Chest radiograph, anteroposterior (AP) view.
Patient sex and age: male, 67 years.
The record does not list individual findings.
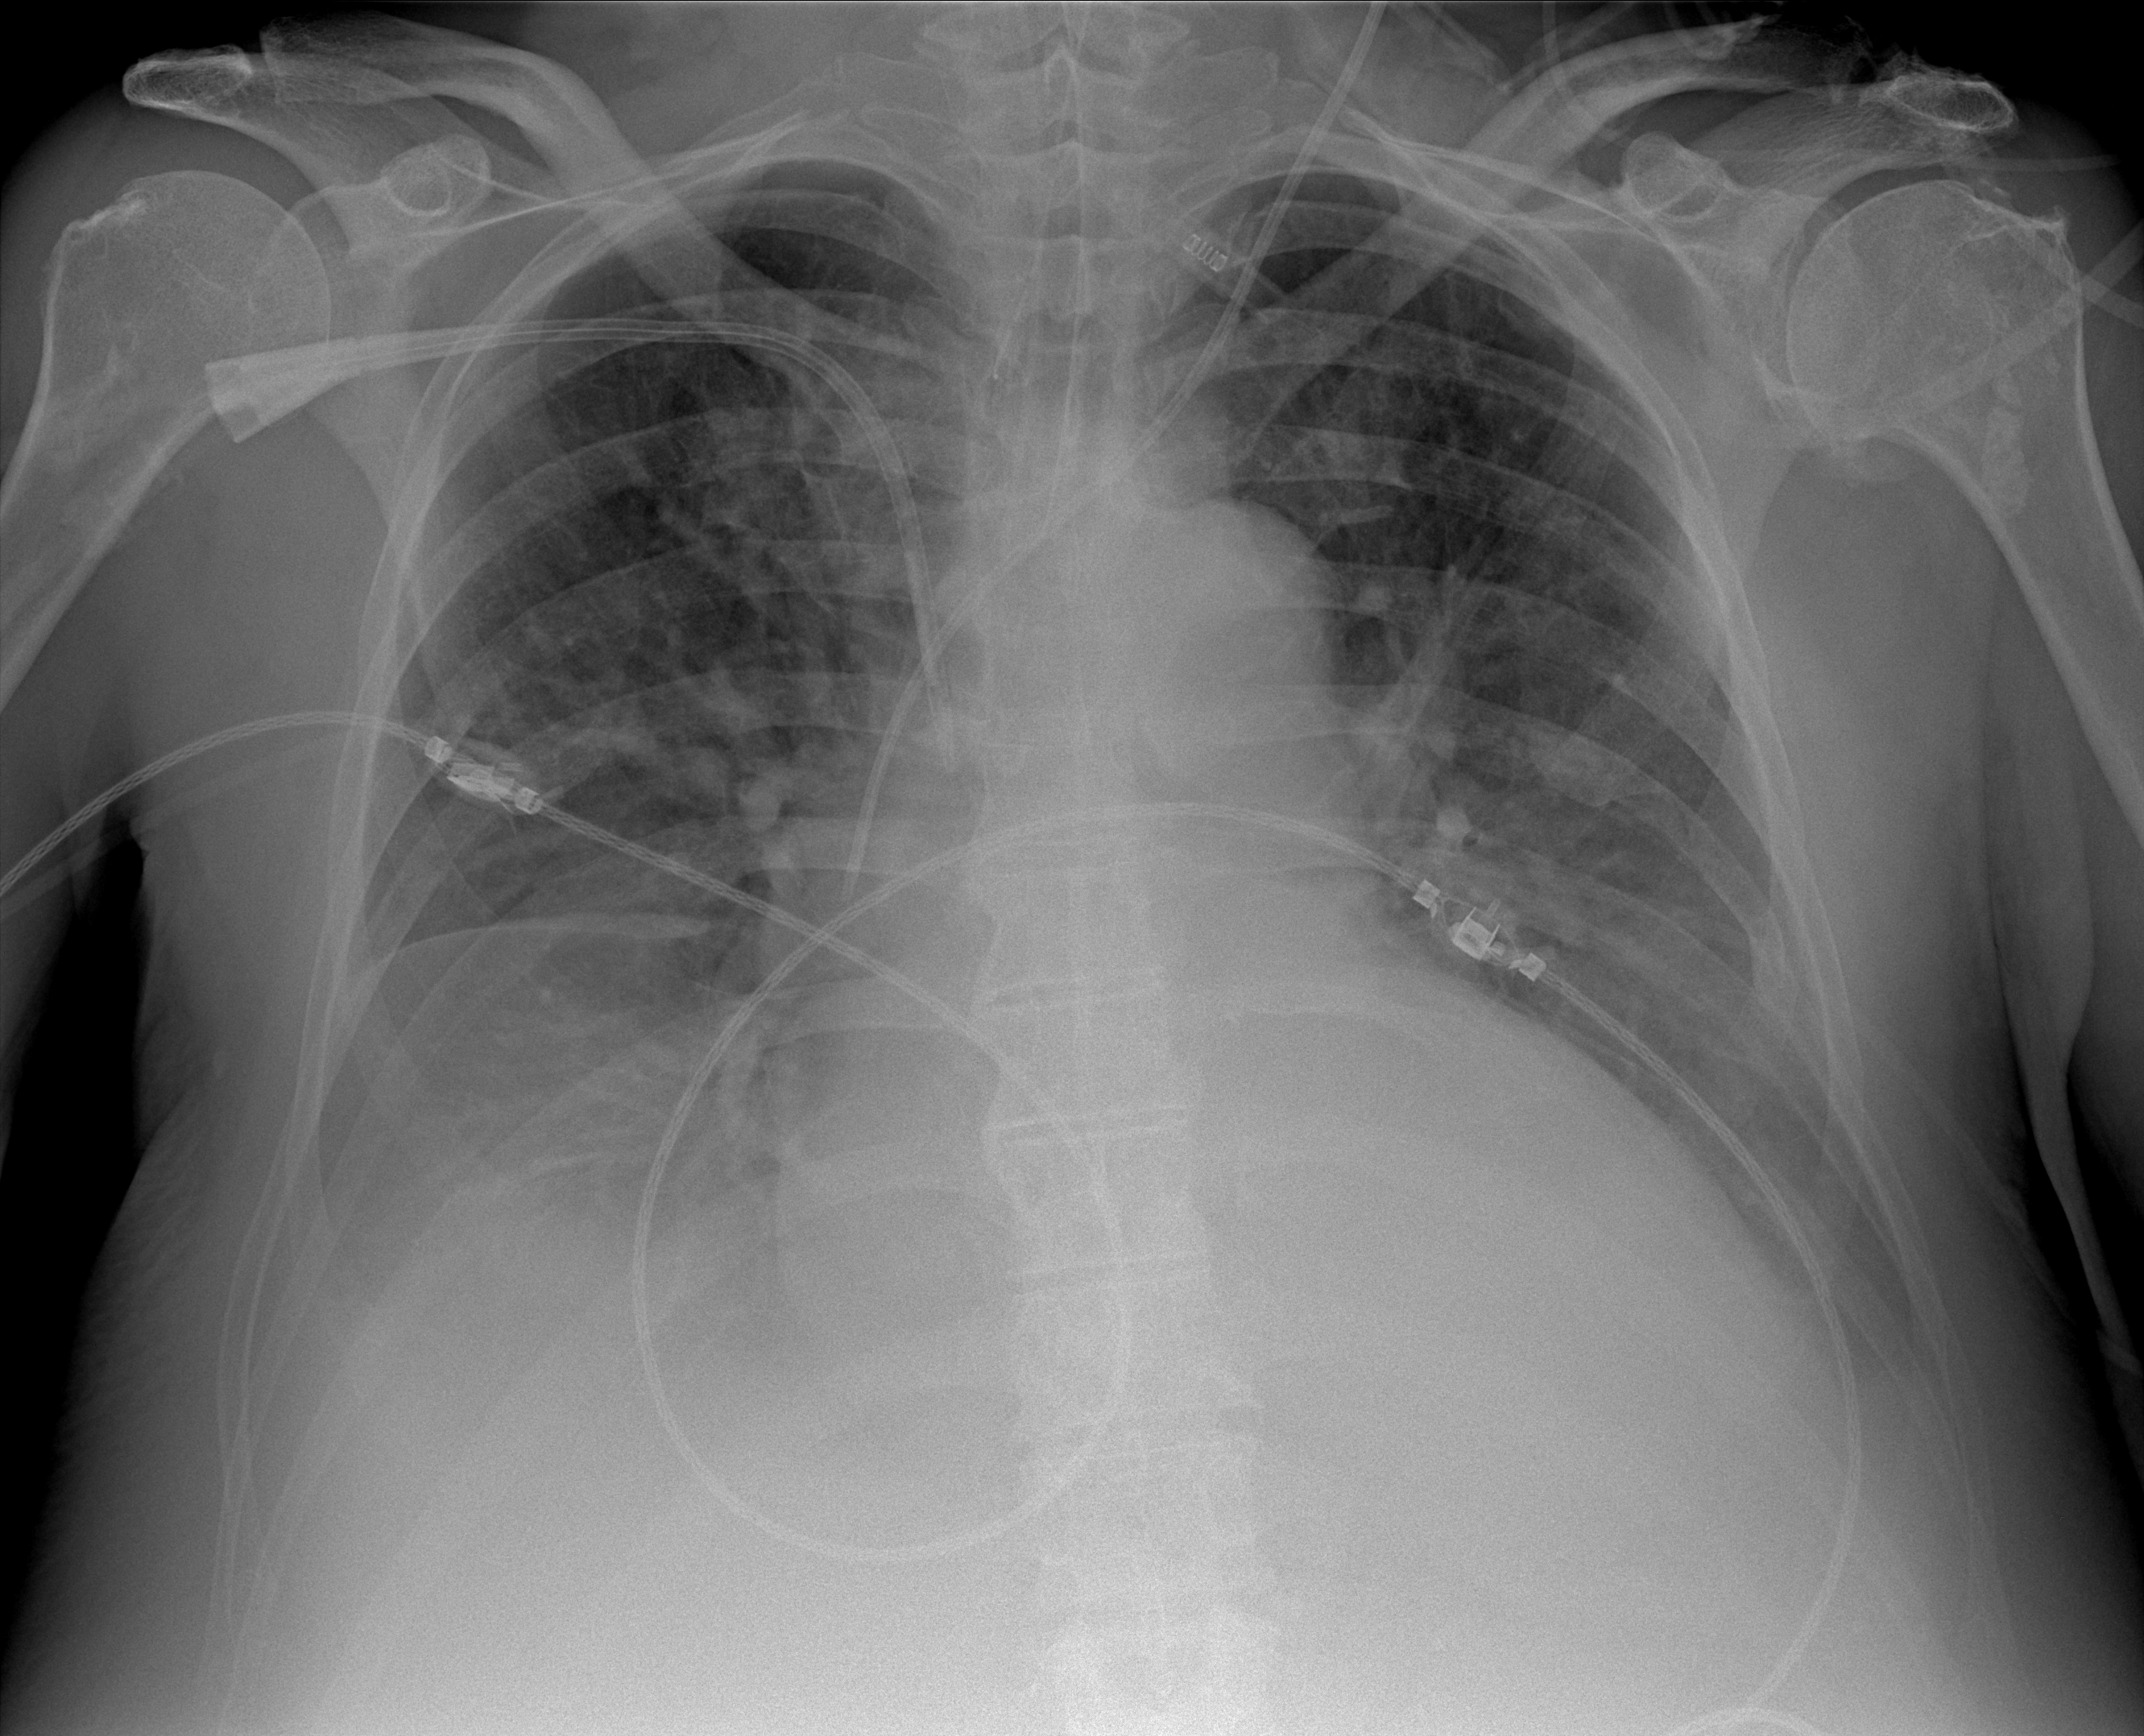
A nasopharyngeal swab did not detect SARS-CoV-2 in this patient.
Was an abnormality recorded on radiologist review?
Yes. Radiologists recorded an abnormal finding.